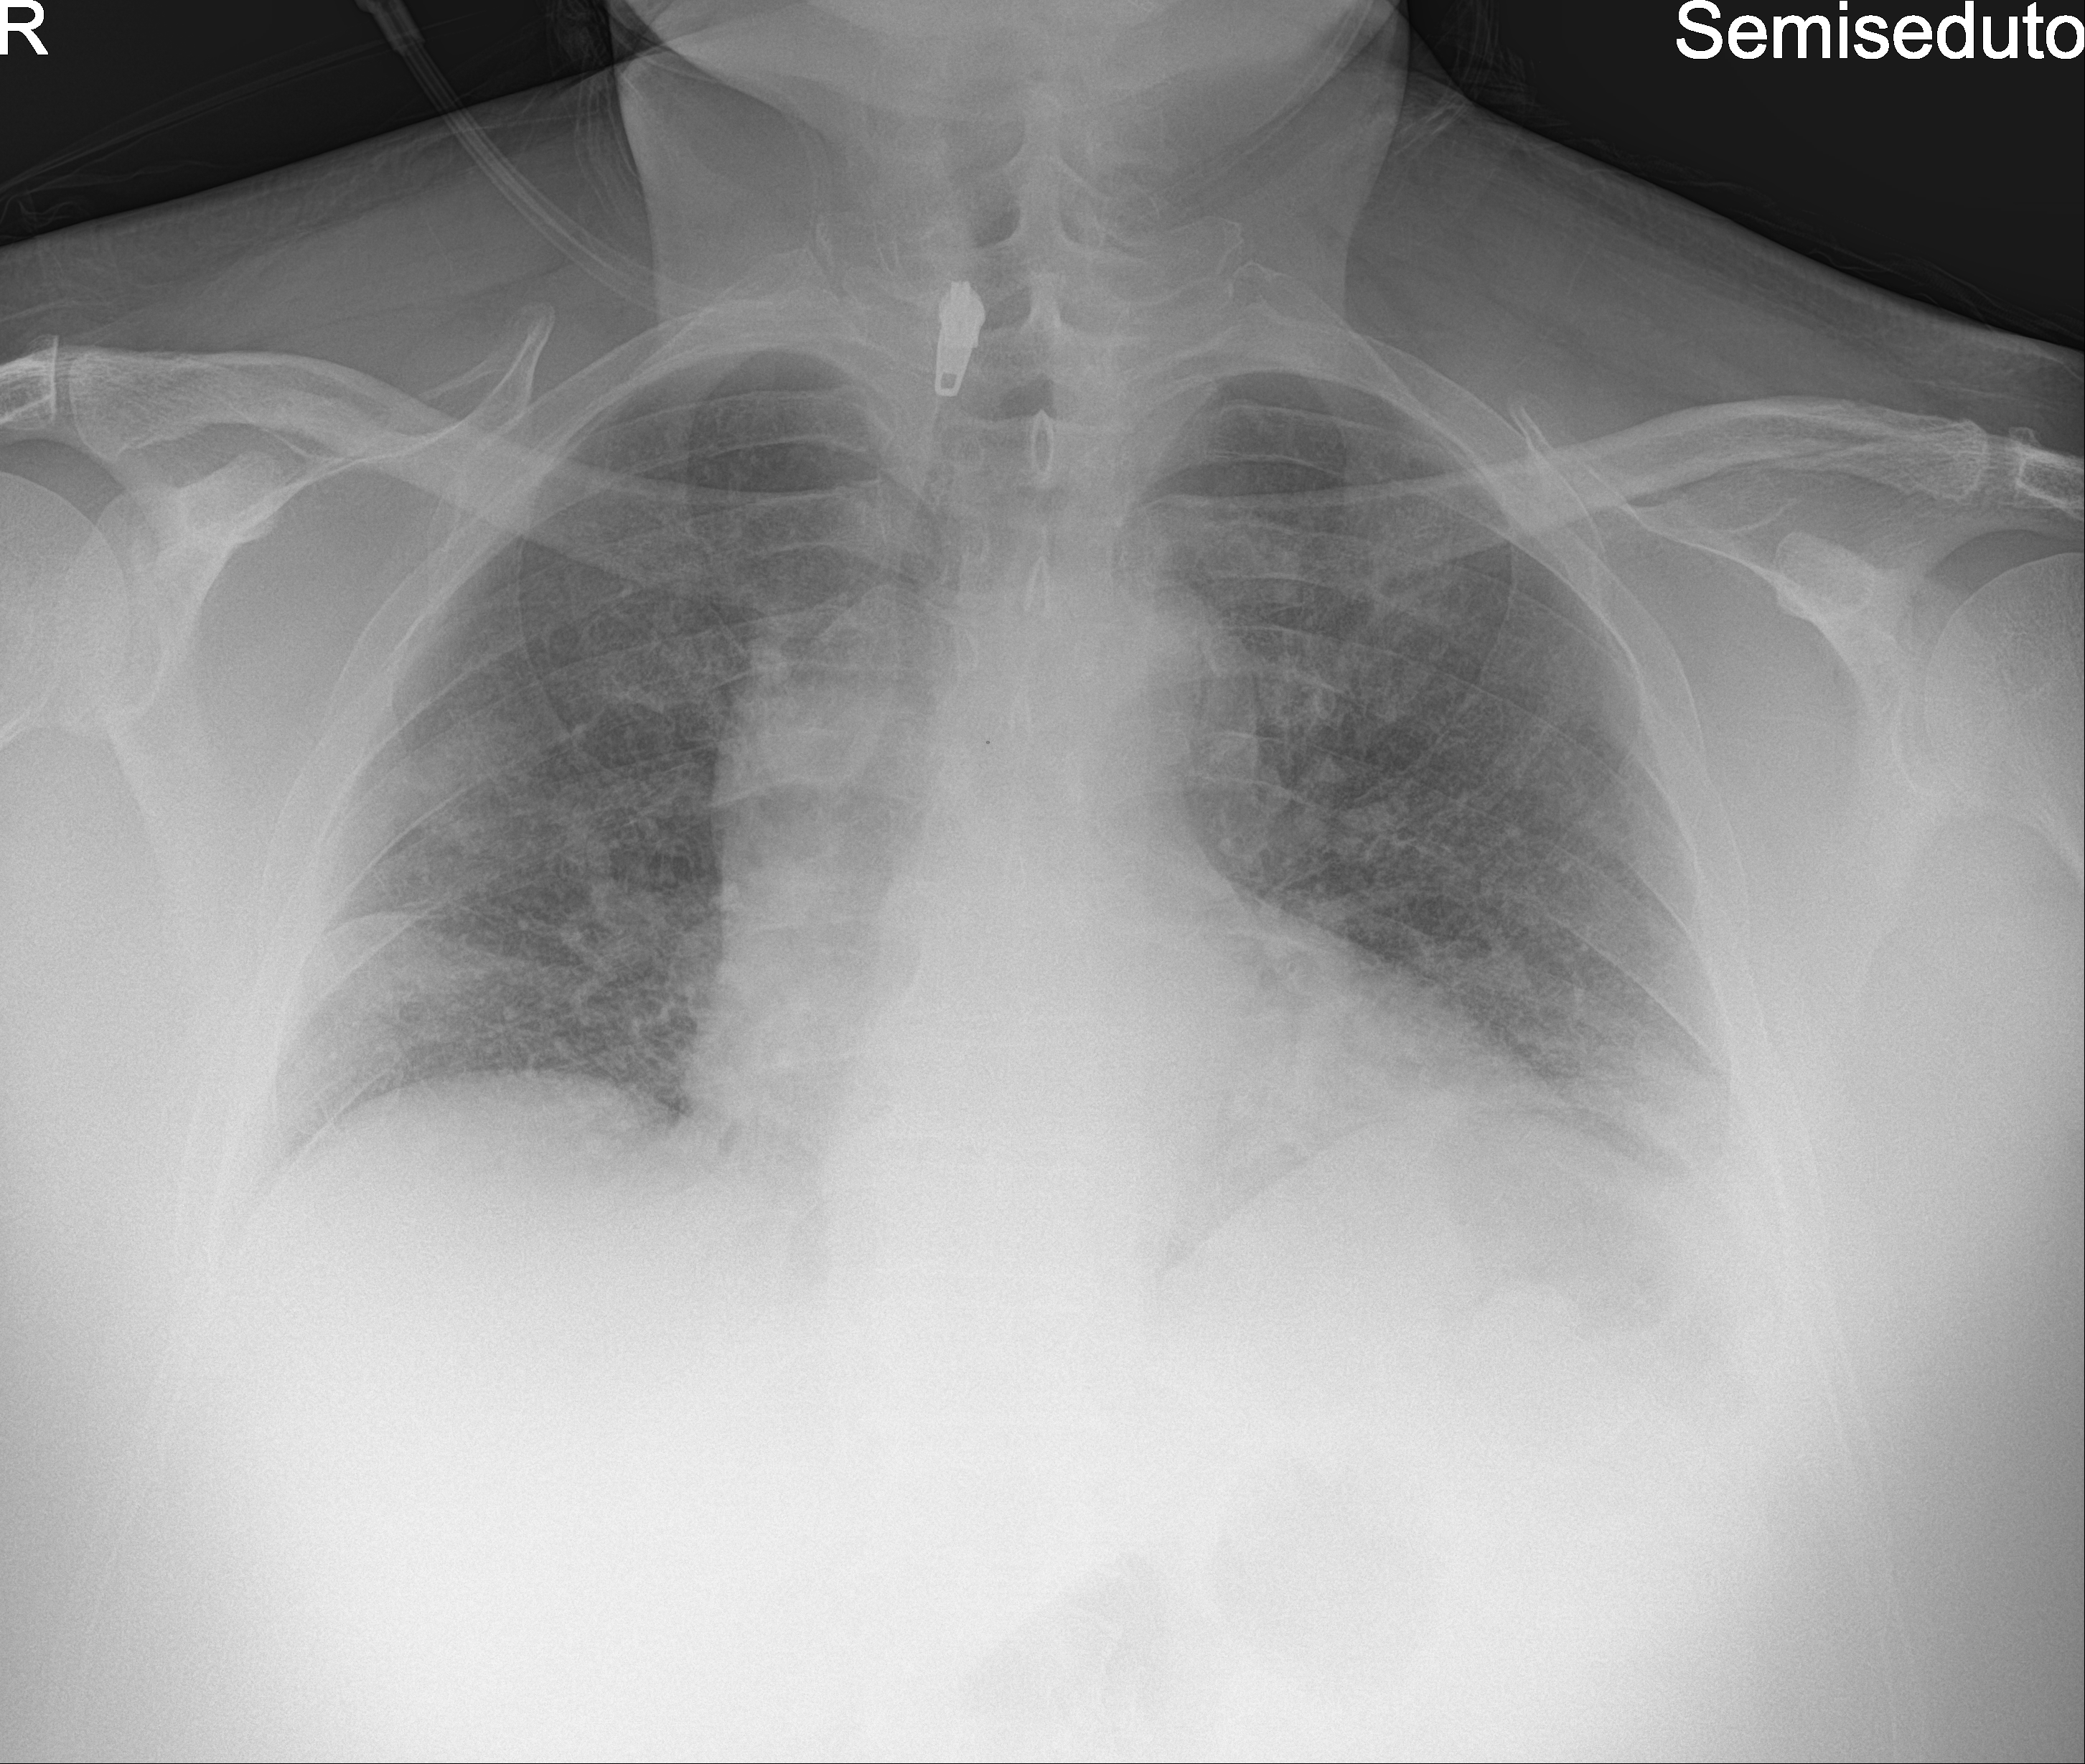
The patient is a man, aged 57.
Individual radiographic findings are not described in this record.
Chest X-ray, AP (anteroposterior) projection.
LABORATORY (SARS-CoV-2, nasopharyngeal swab):
Positive.